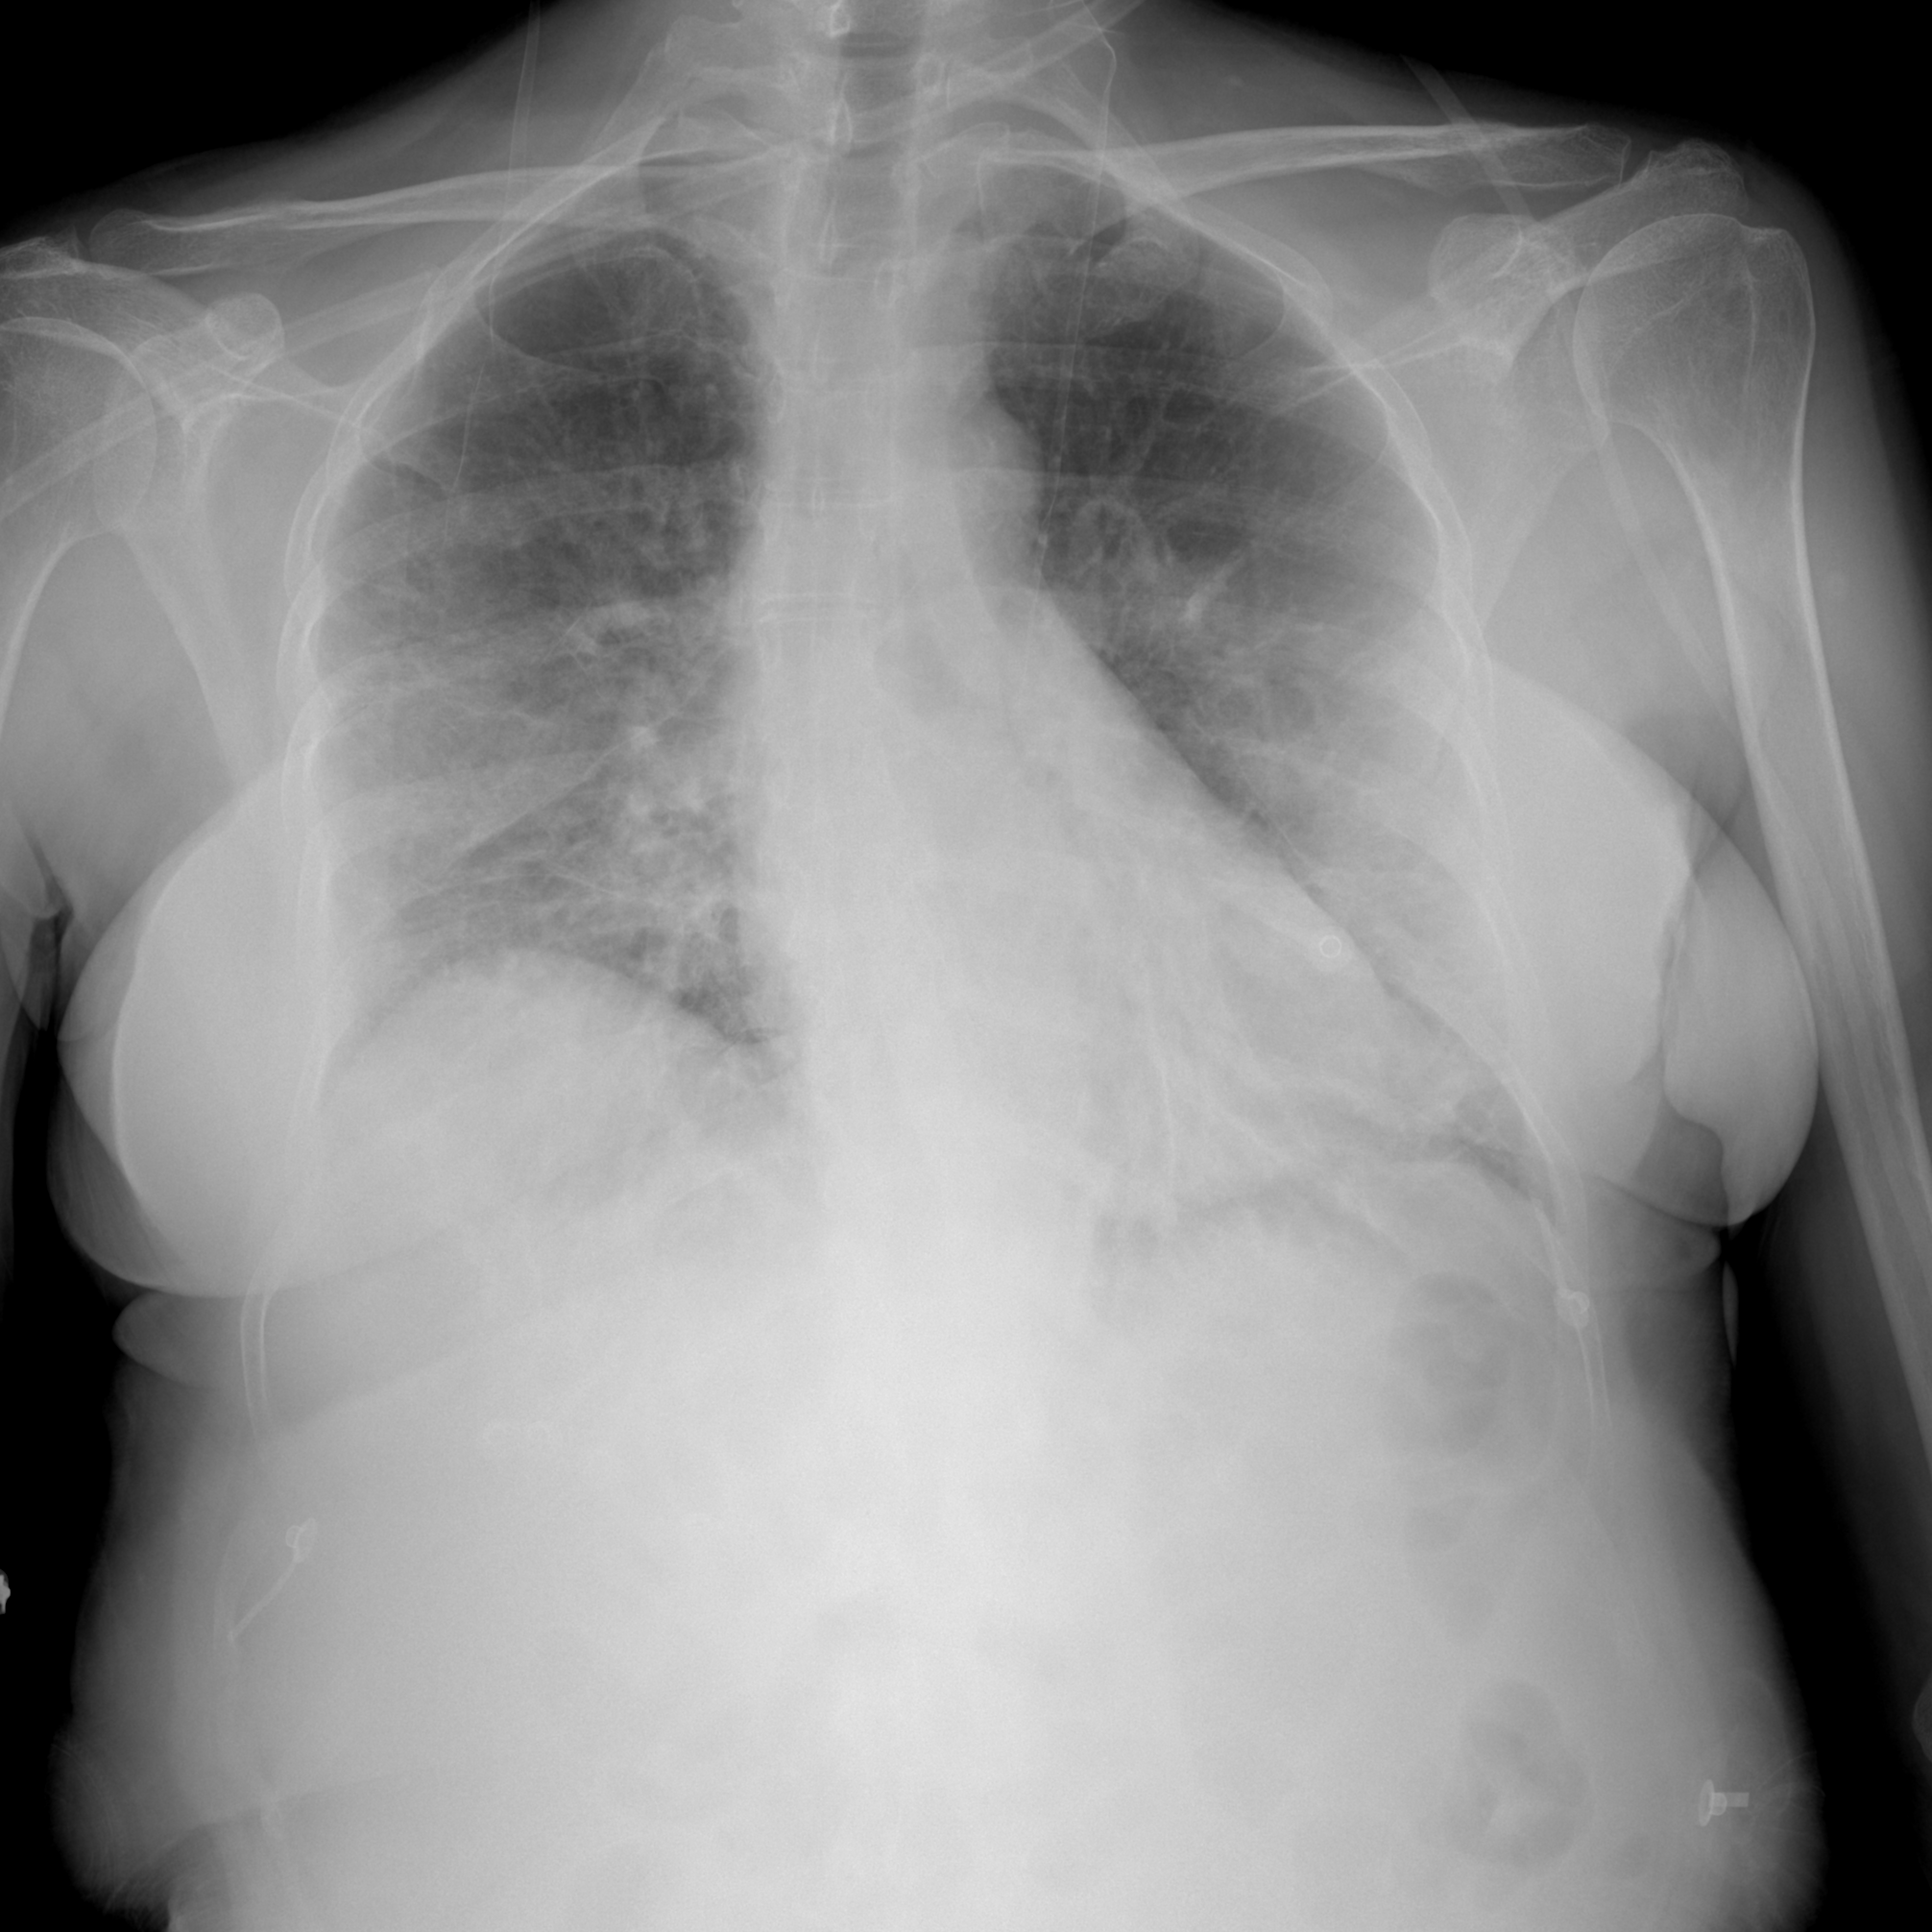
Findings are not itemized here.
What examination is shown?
Radiograph of the thorax, AP (anteroposterior) projection.
The patient tested positive for COVID-19 on a nasopharyngeal swab.